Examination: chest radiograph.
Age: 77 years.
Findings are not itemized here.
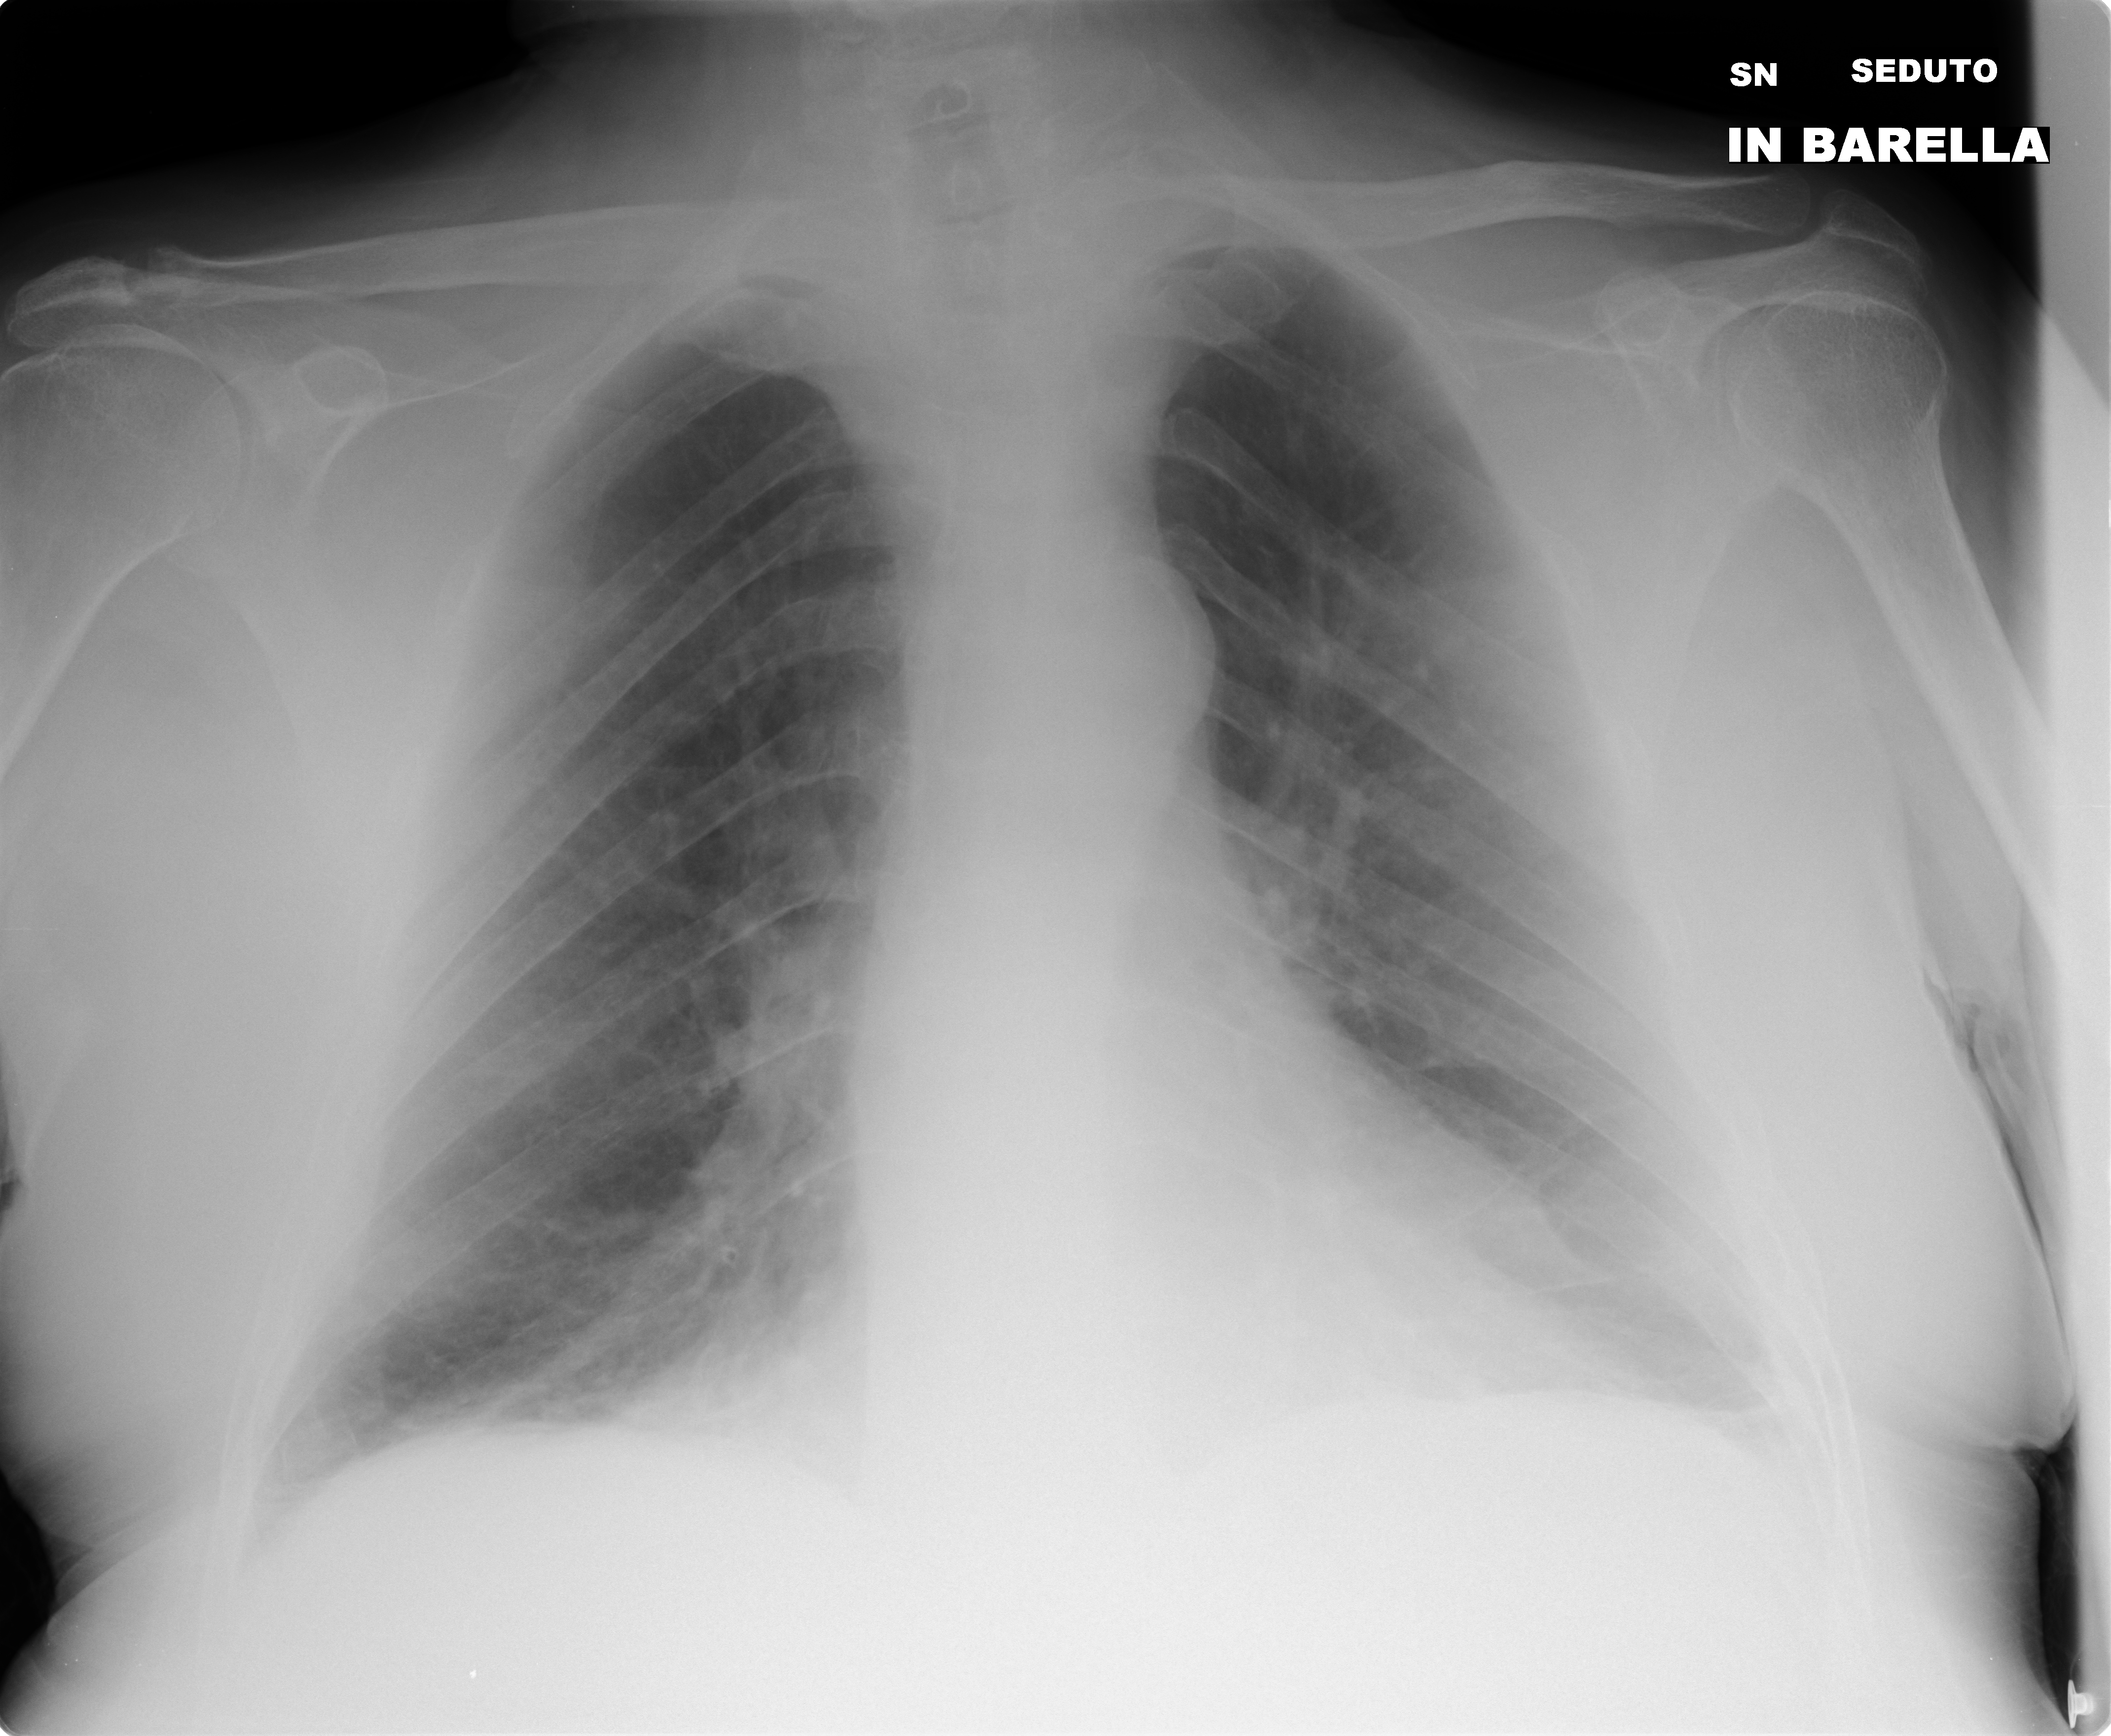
Sex: male
COVID-19 swab: negative
Radiologist review: no apparent lung pathology